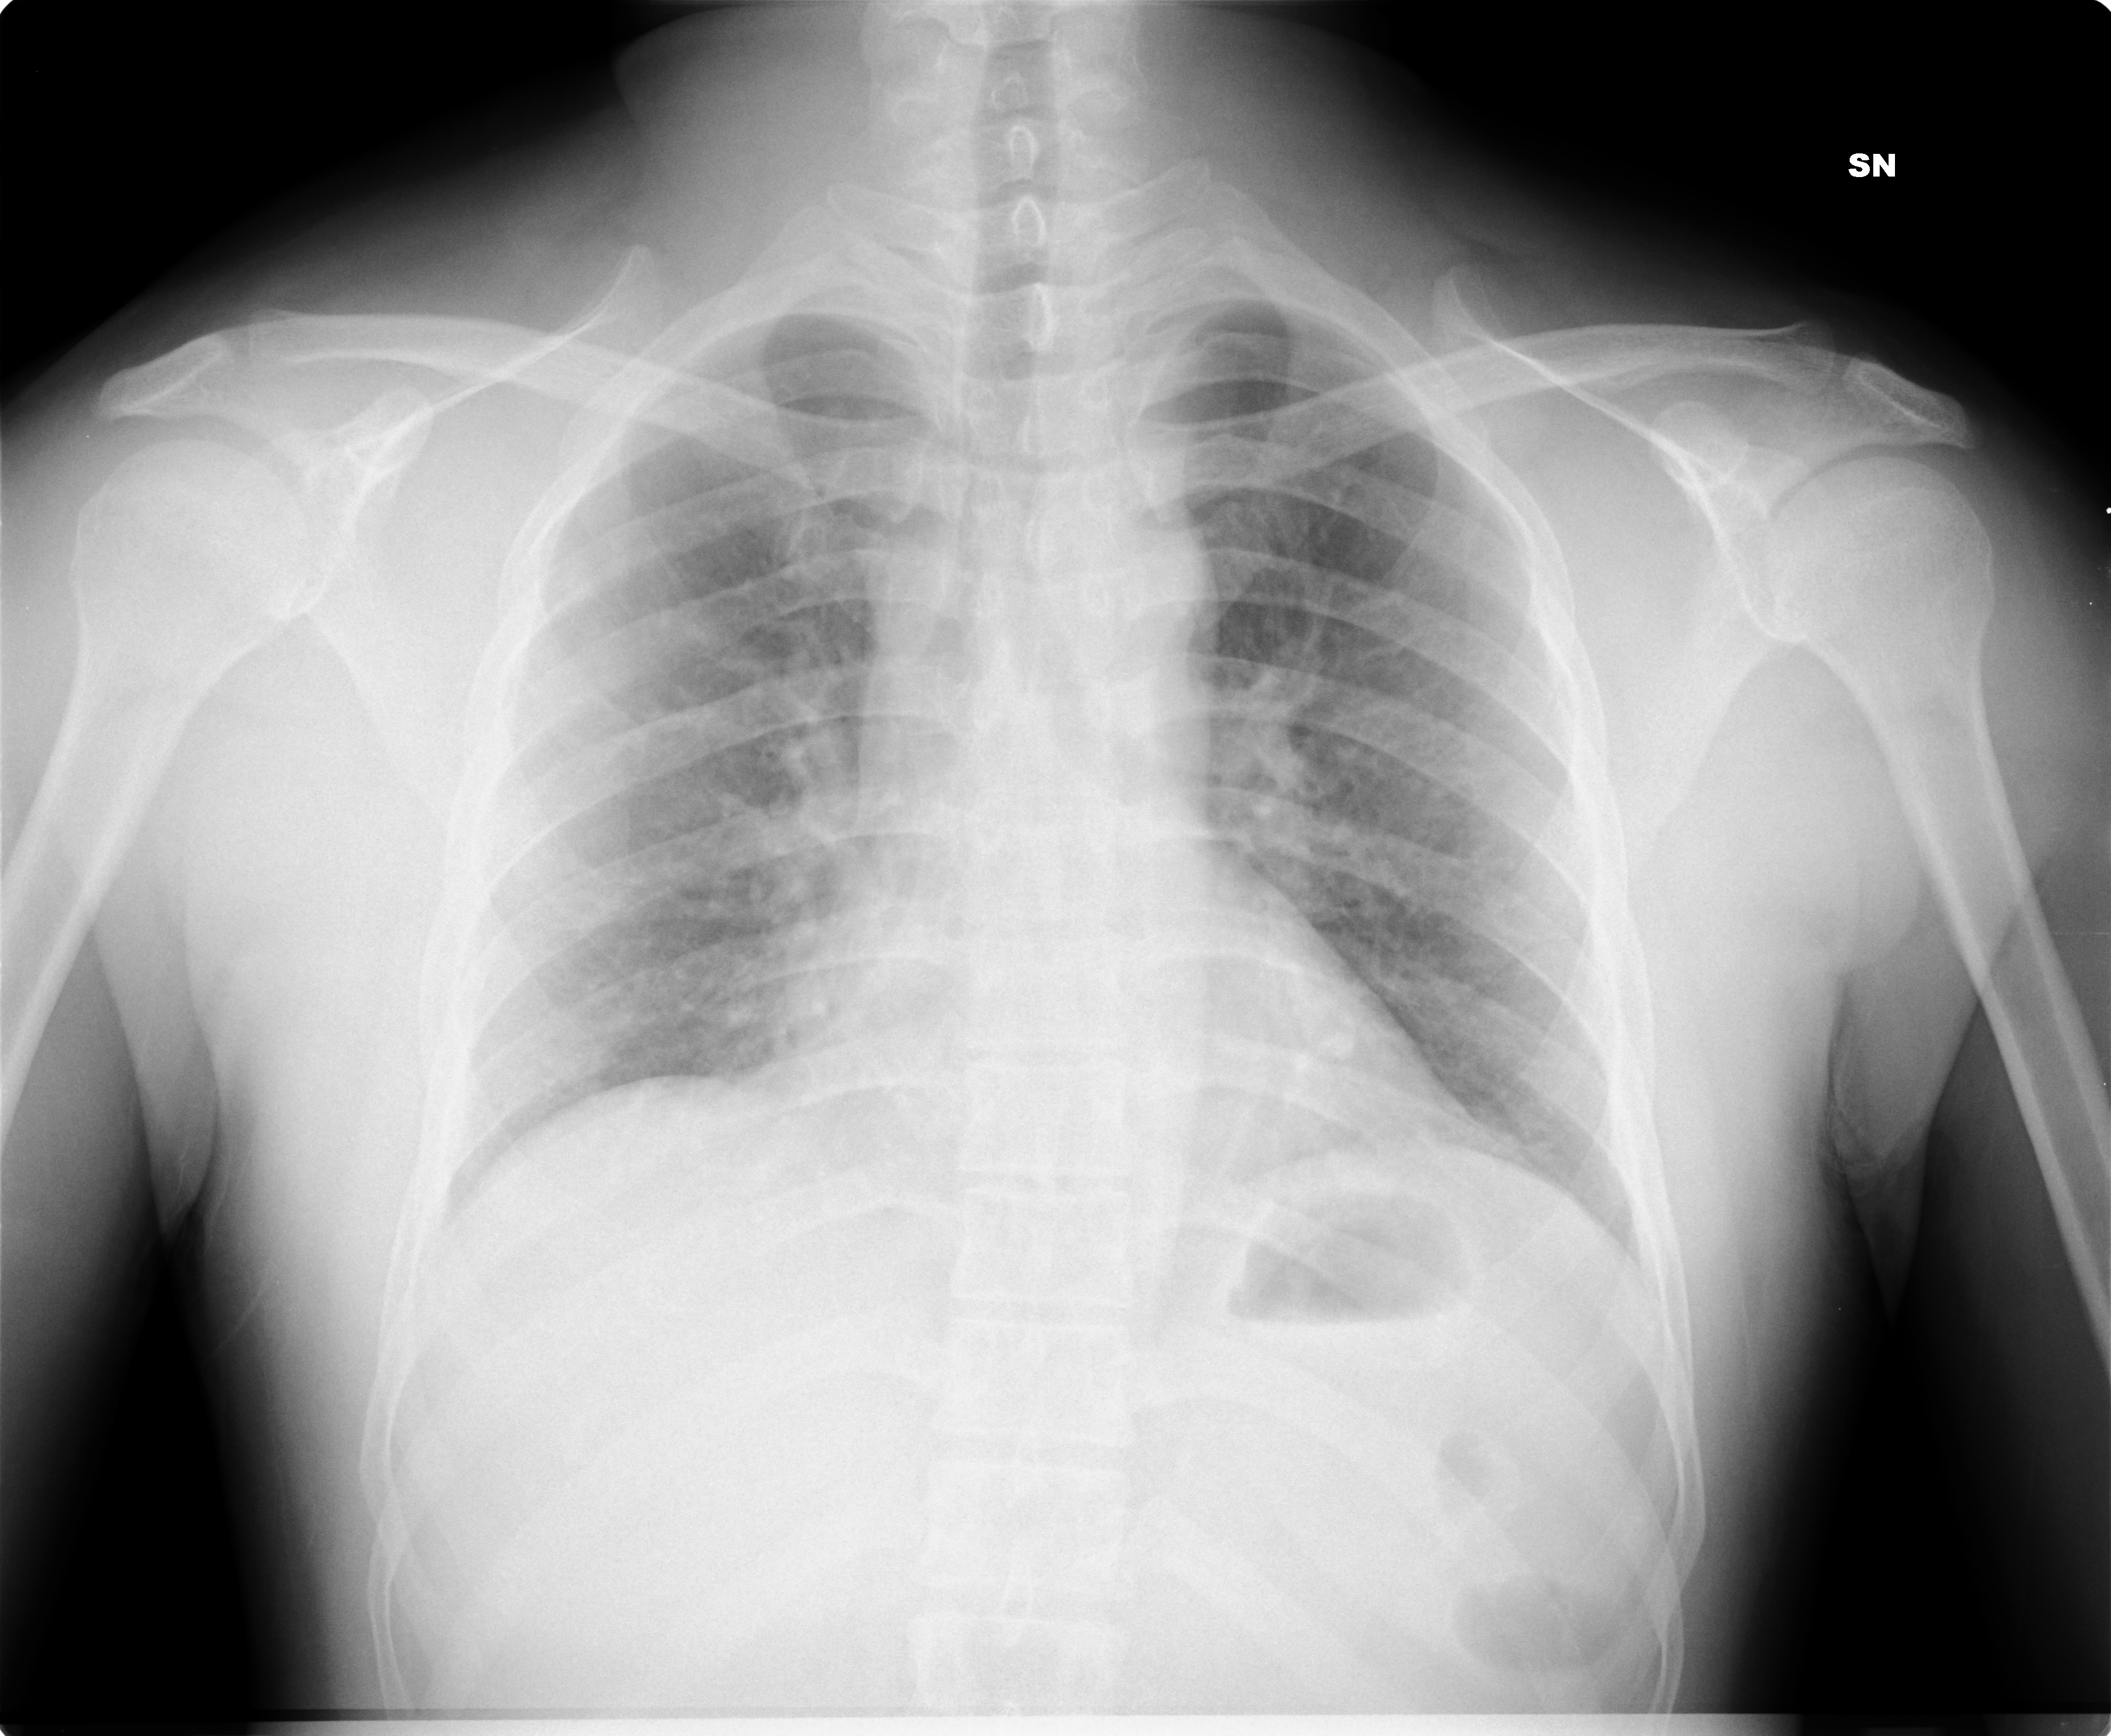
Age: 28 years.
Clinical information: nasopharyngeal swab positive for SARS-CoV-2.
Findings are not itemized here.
Chest X-ray.
On radiologist review, no apparent lung pathology was seen.